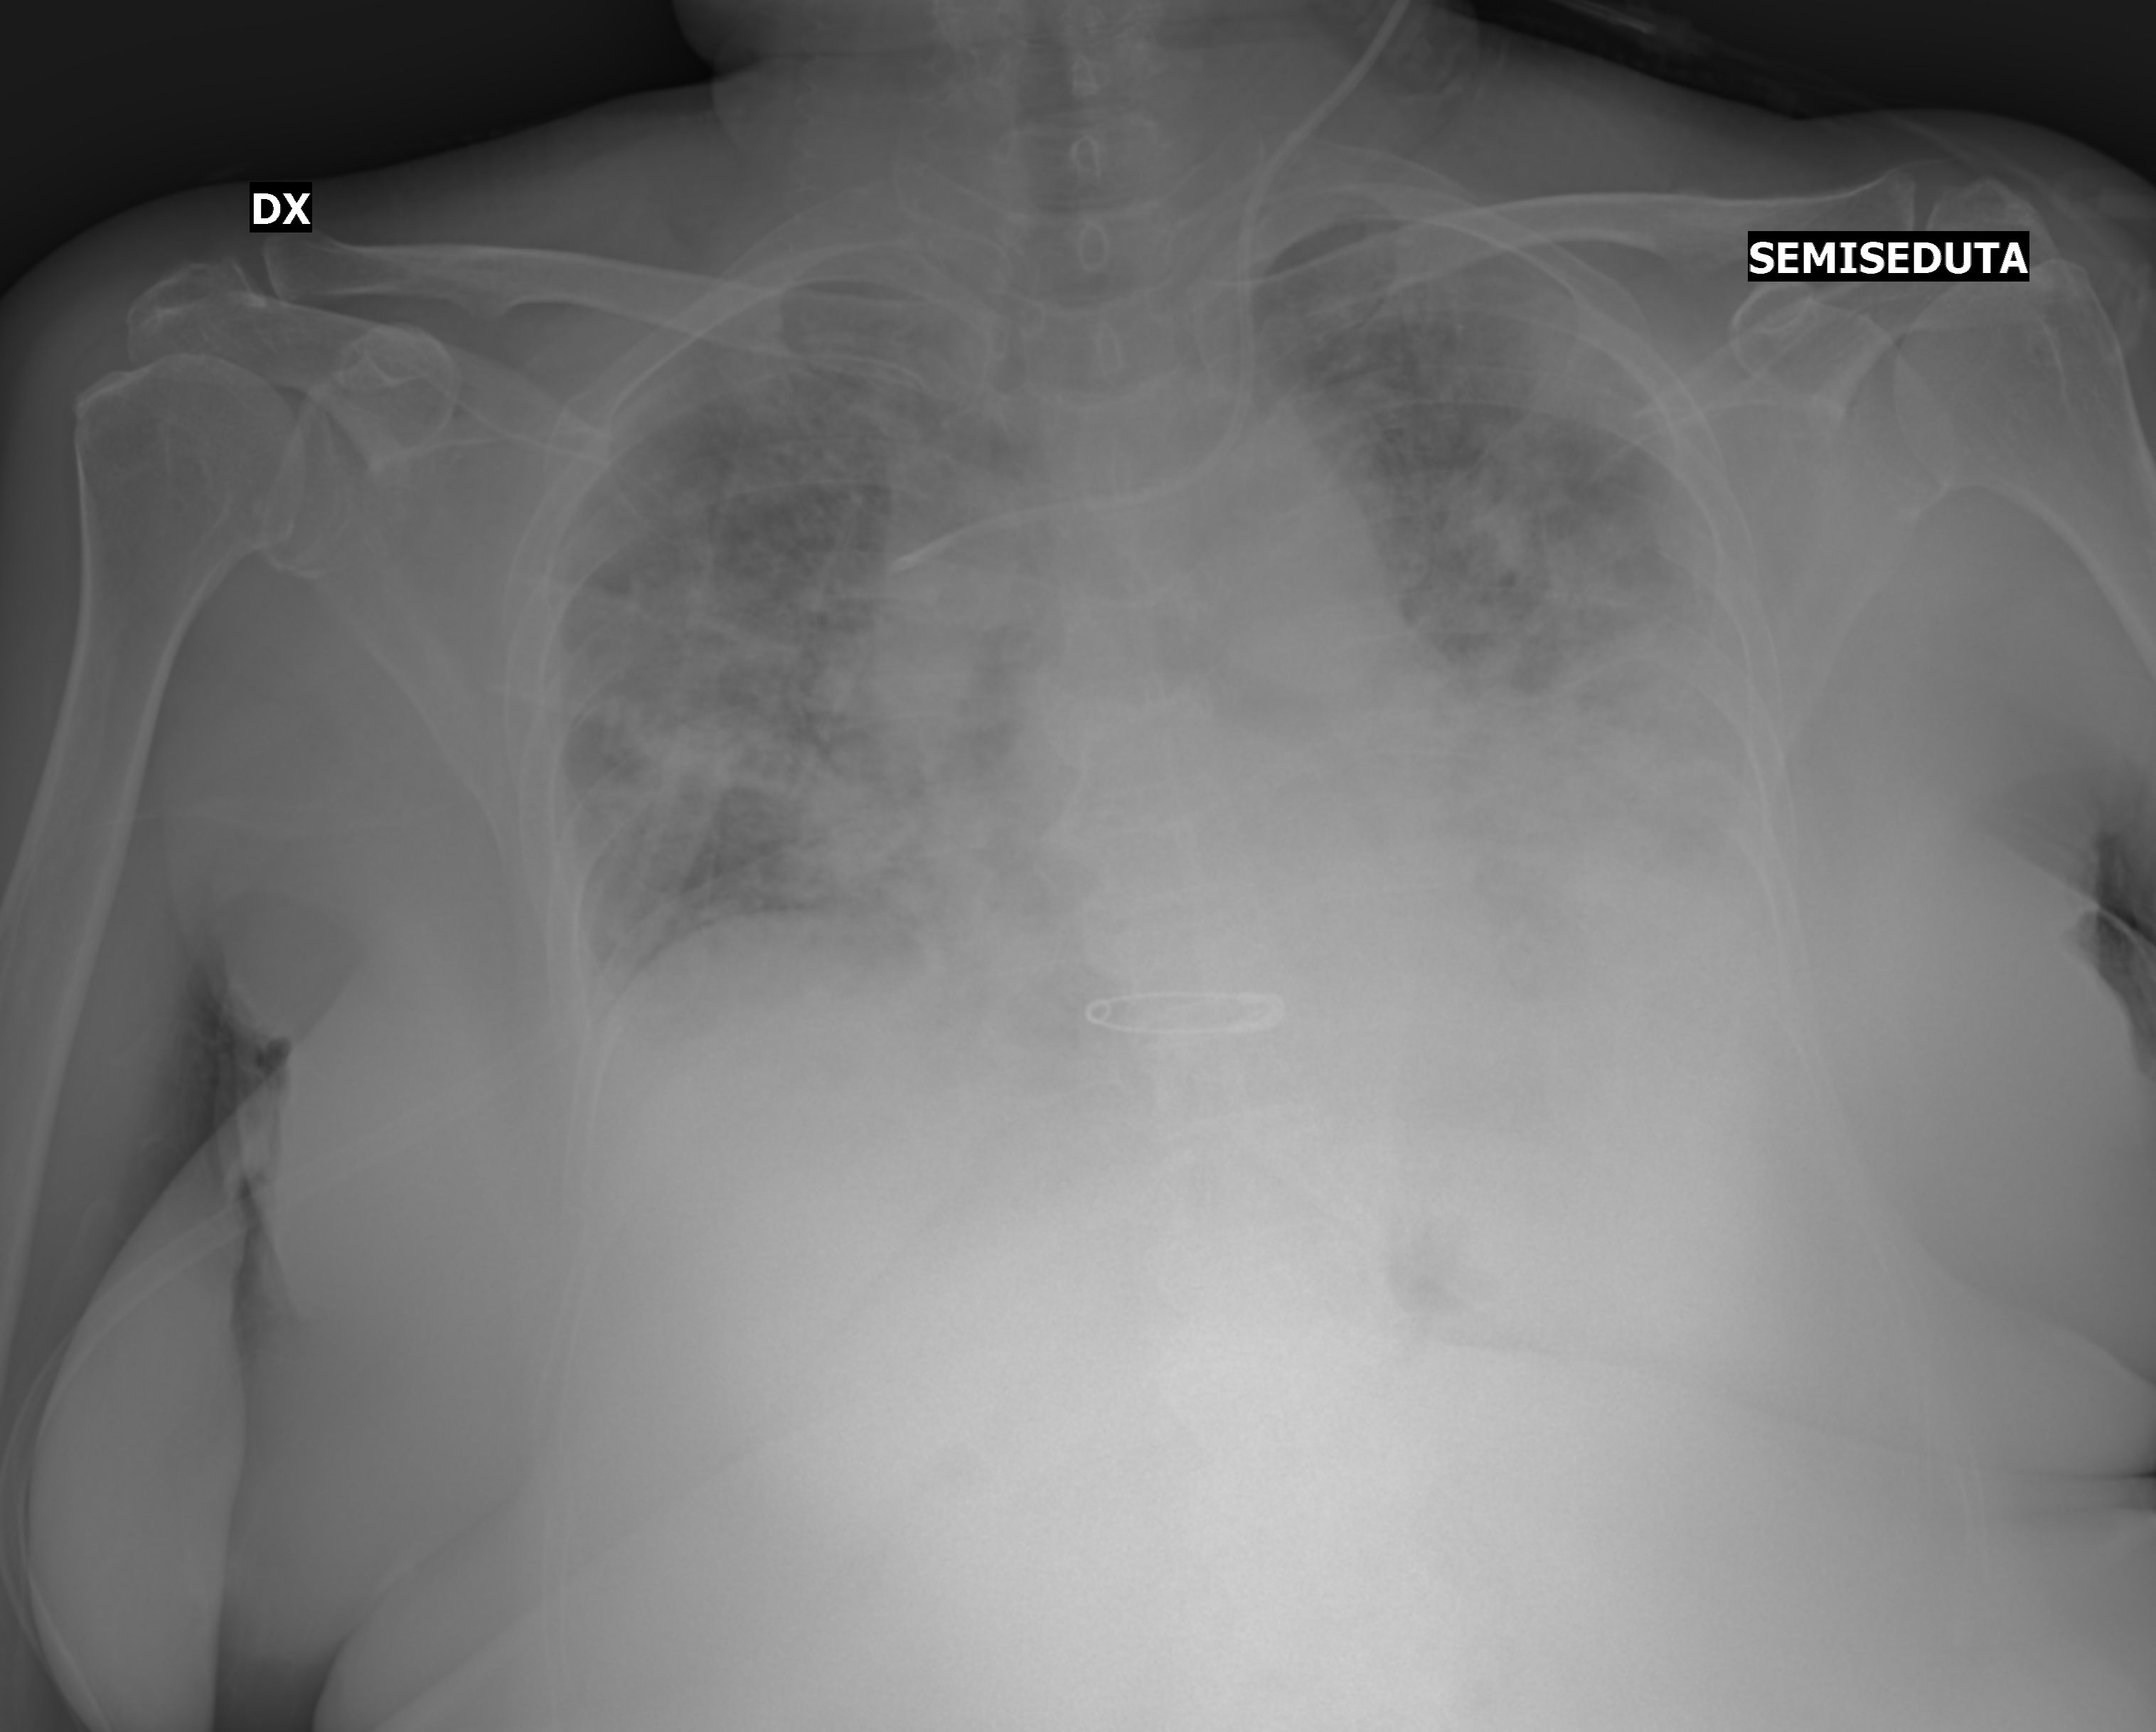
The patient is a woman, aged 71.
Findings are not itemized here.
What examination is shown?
Plain film of the chest, anteroposterior (AP) view.
Laboratory testing of a nasopharyngeal swab was positive for SARS-CoV-2.